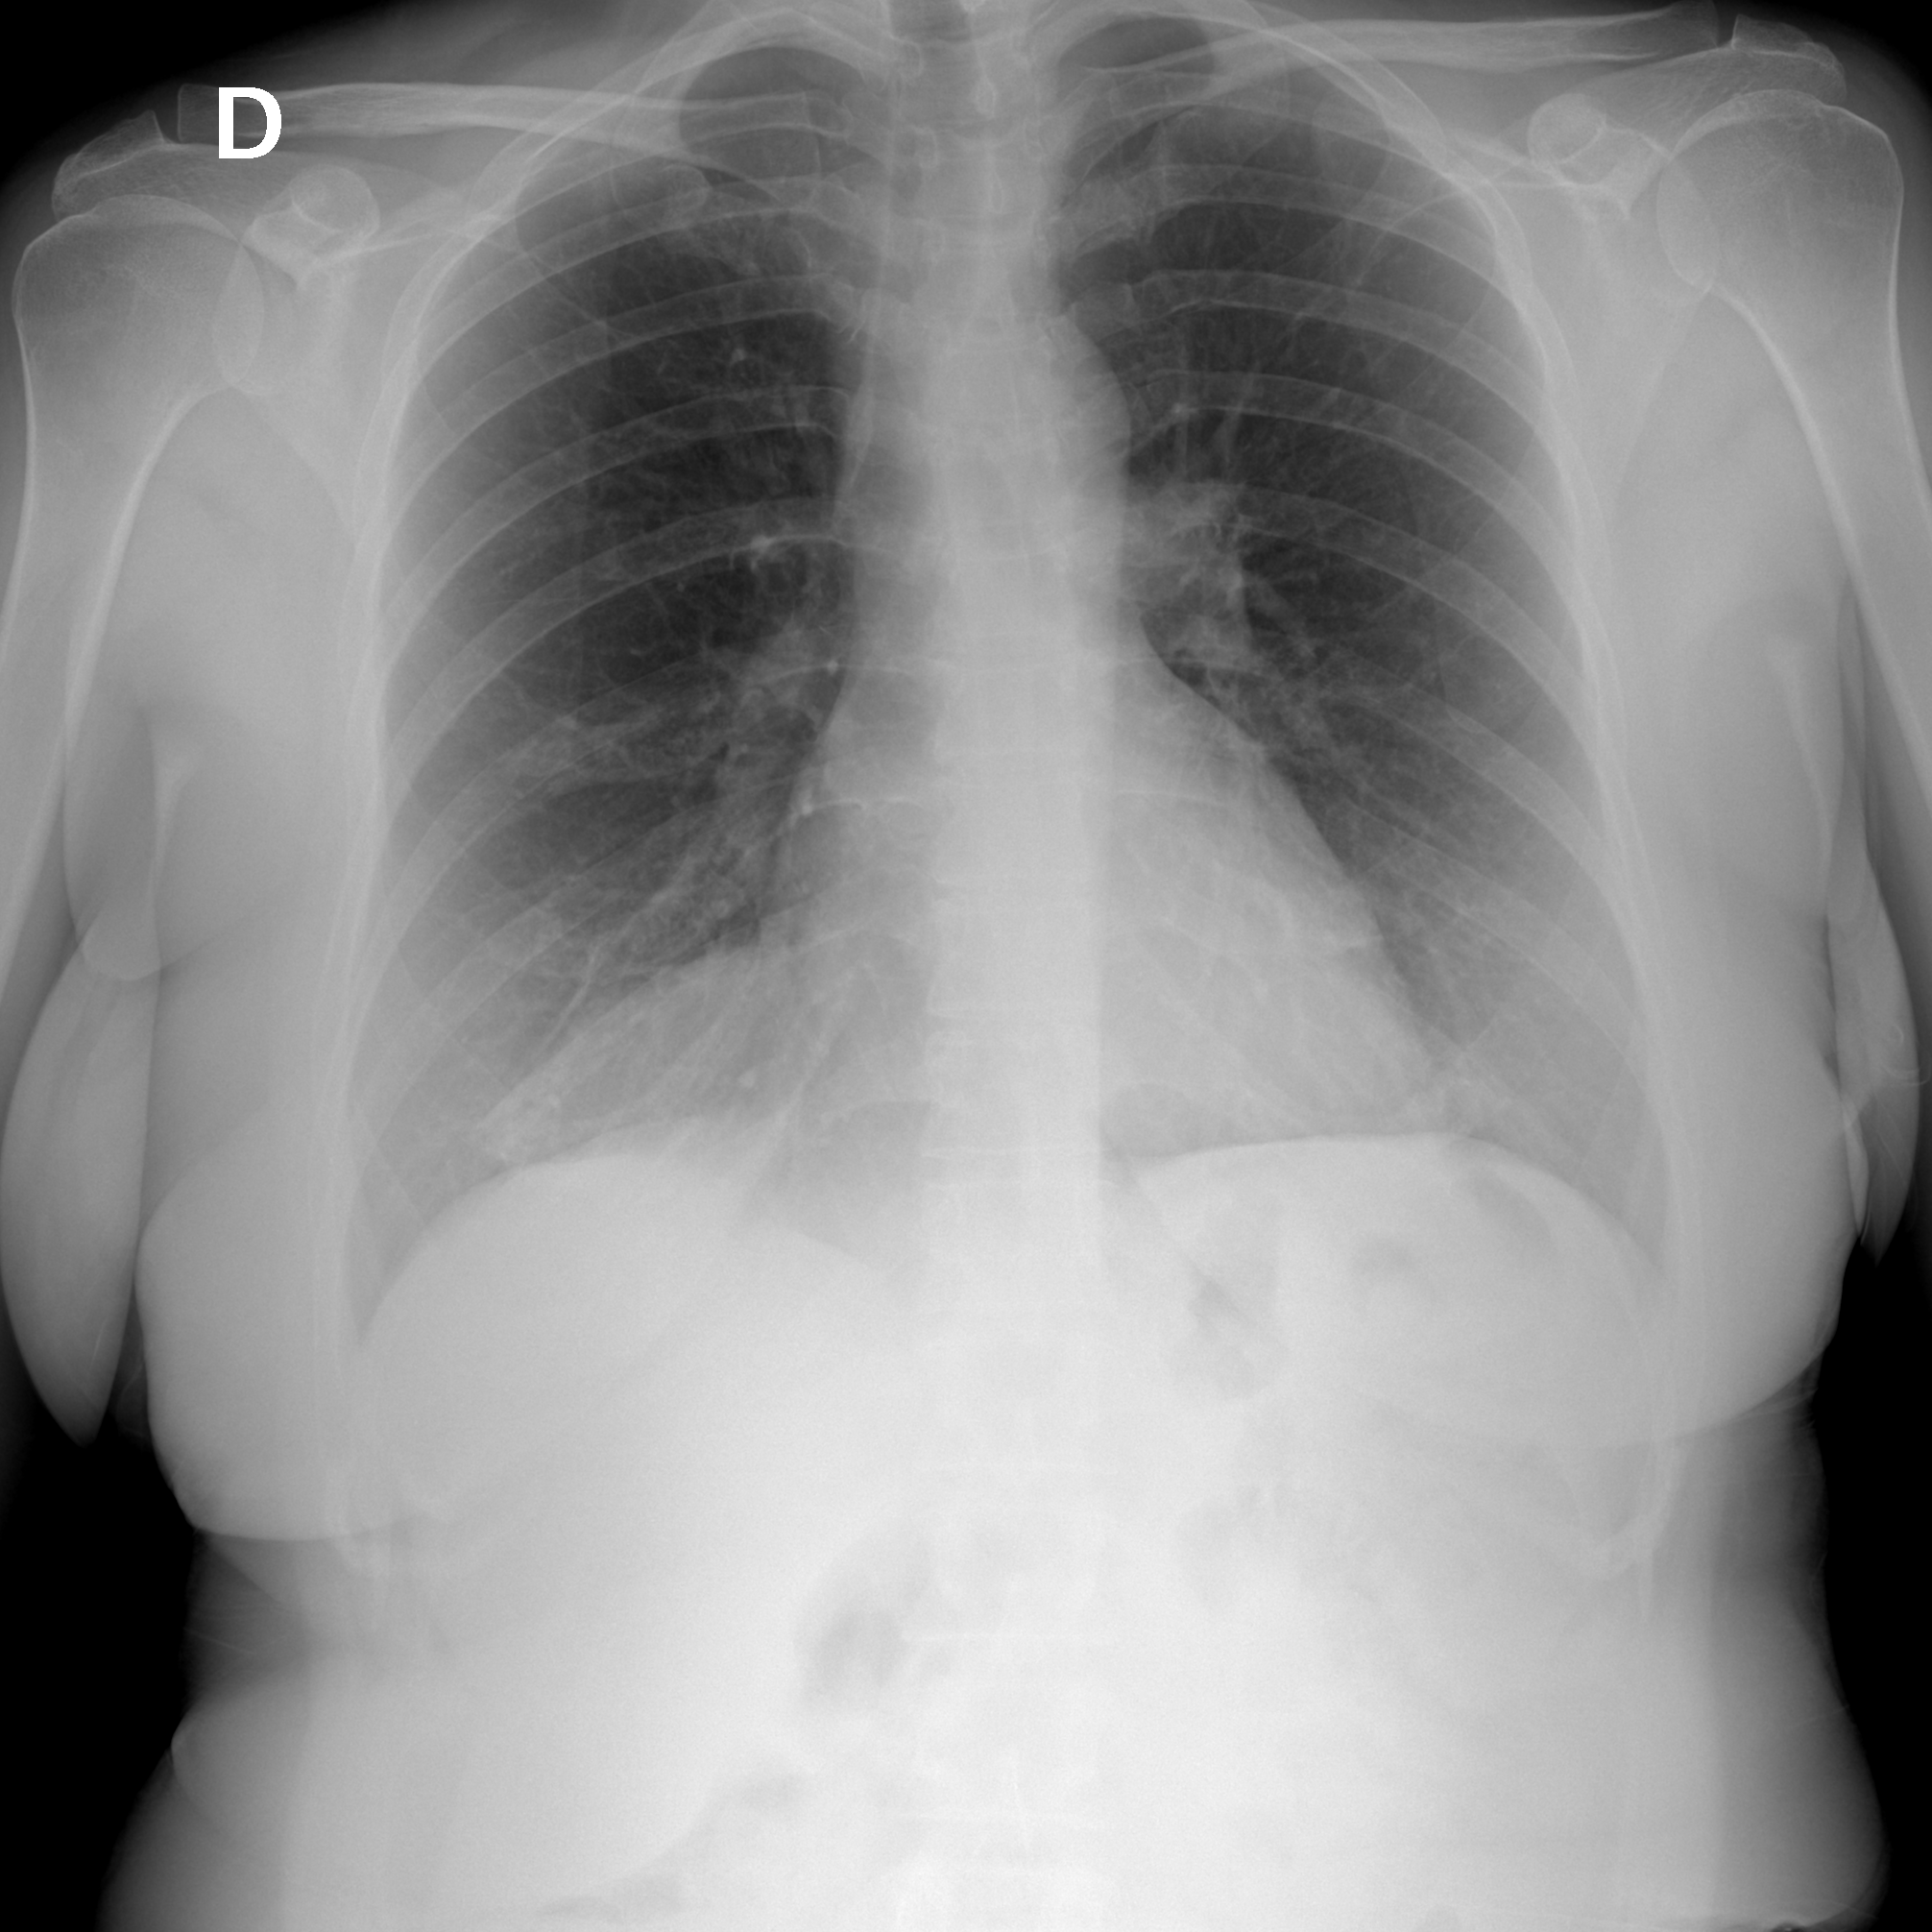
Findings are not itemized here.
{"exam": "CXR", "covid19_swab": "positive (virus detected)"}